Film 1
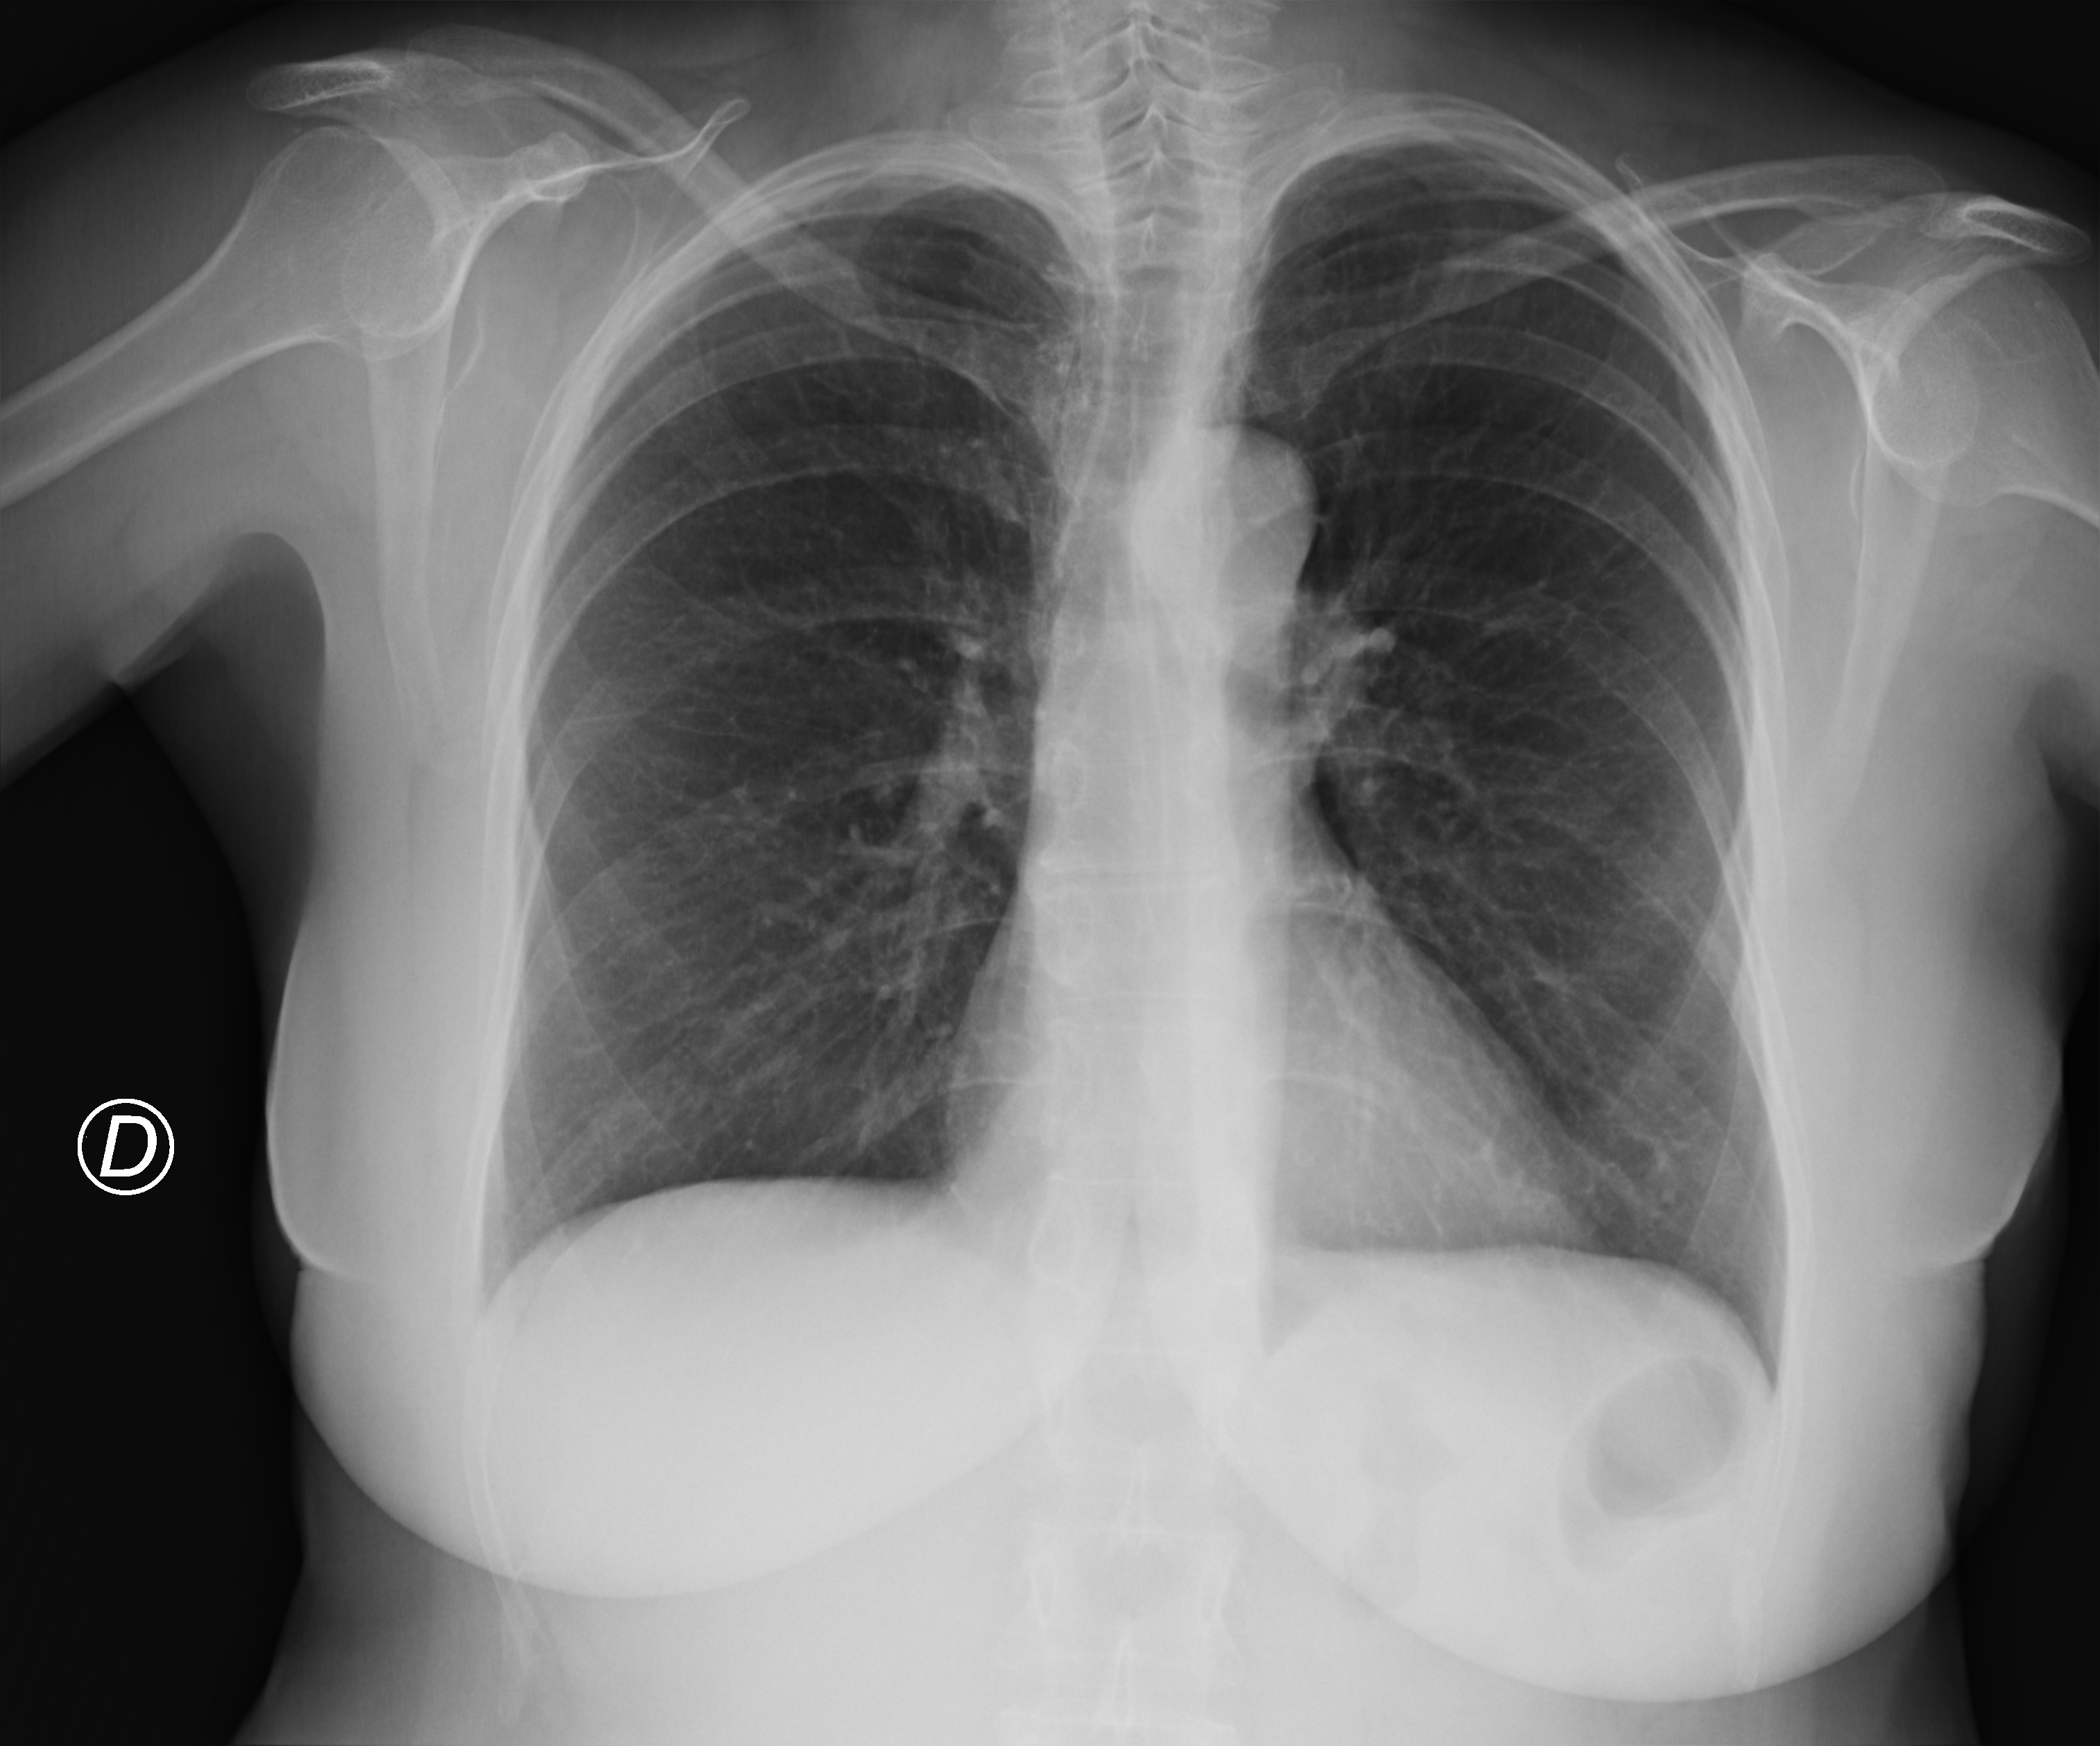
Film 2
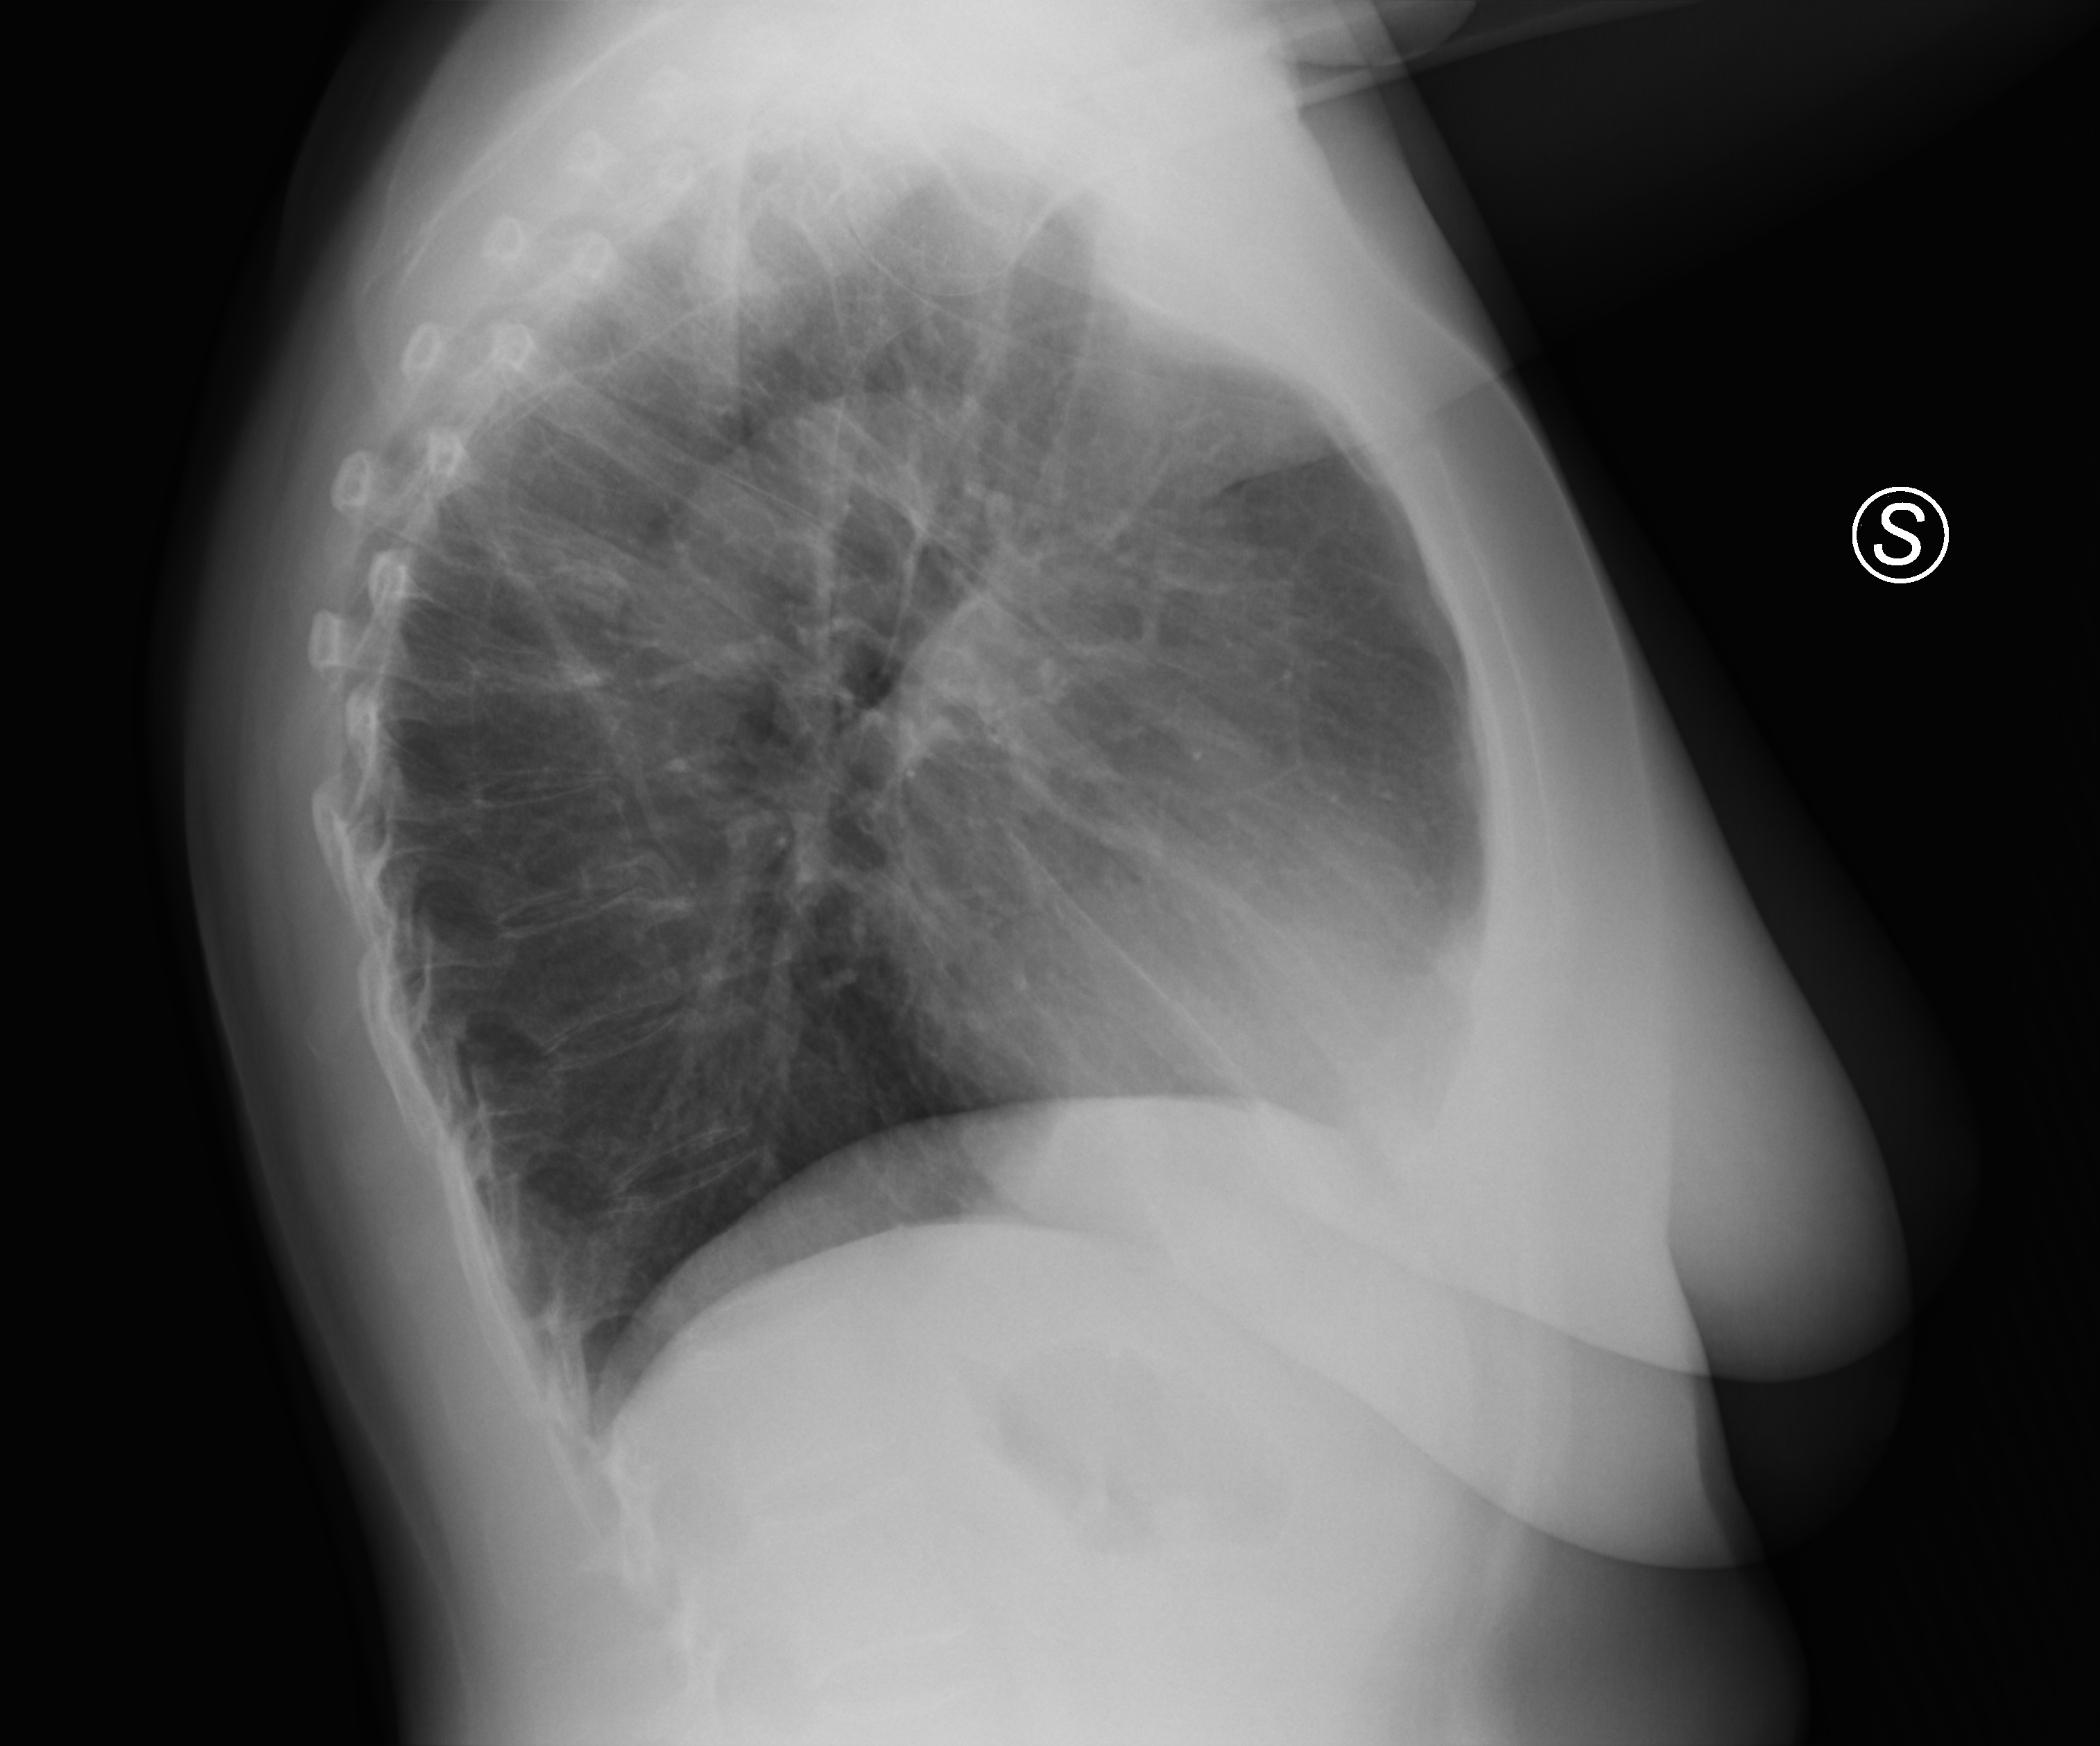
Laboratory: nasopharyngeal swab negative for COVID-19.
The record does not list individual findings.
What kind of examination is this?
Chest radiographs from one examination: PA (Film 1), lateral (Film 2).
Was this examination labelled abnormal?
No. No apparent lung abnormality was recorded.